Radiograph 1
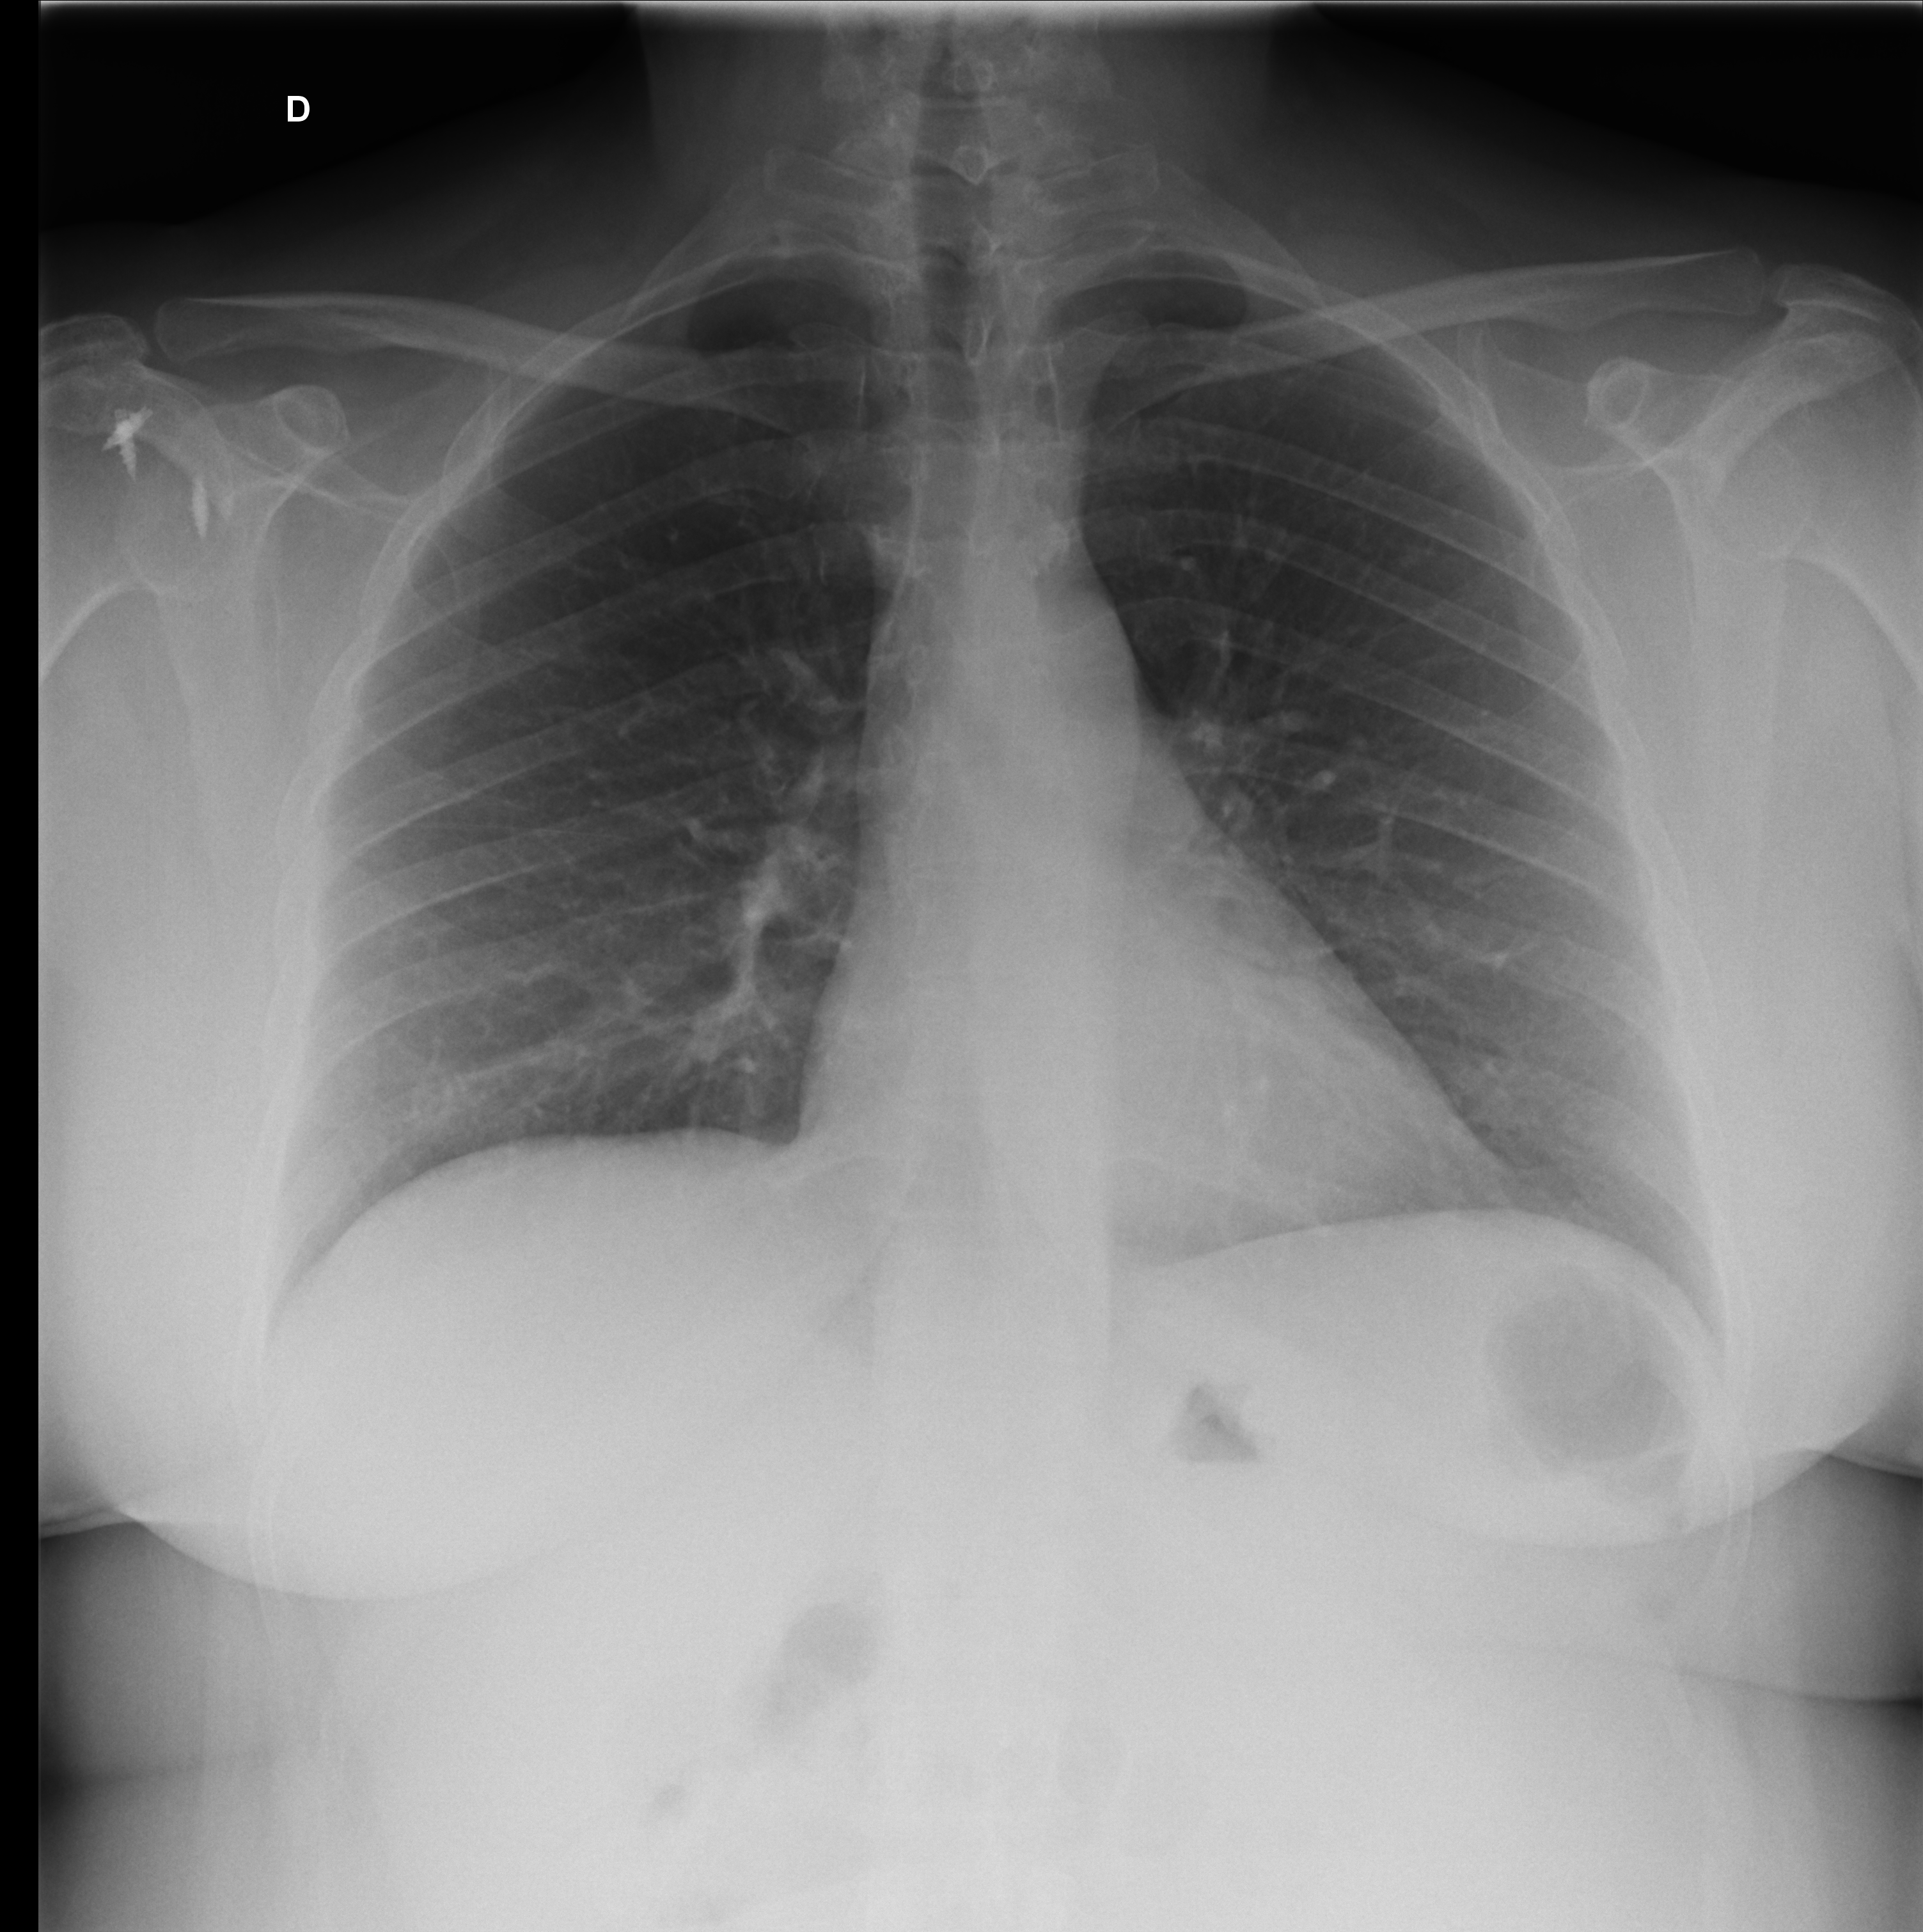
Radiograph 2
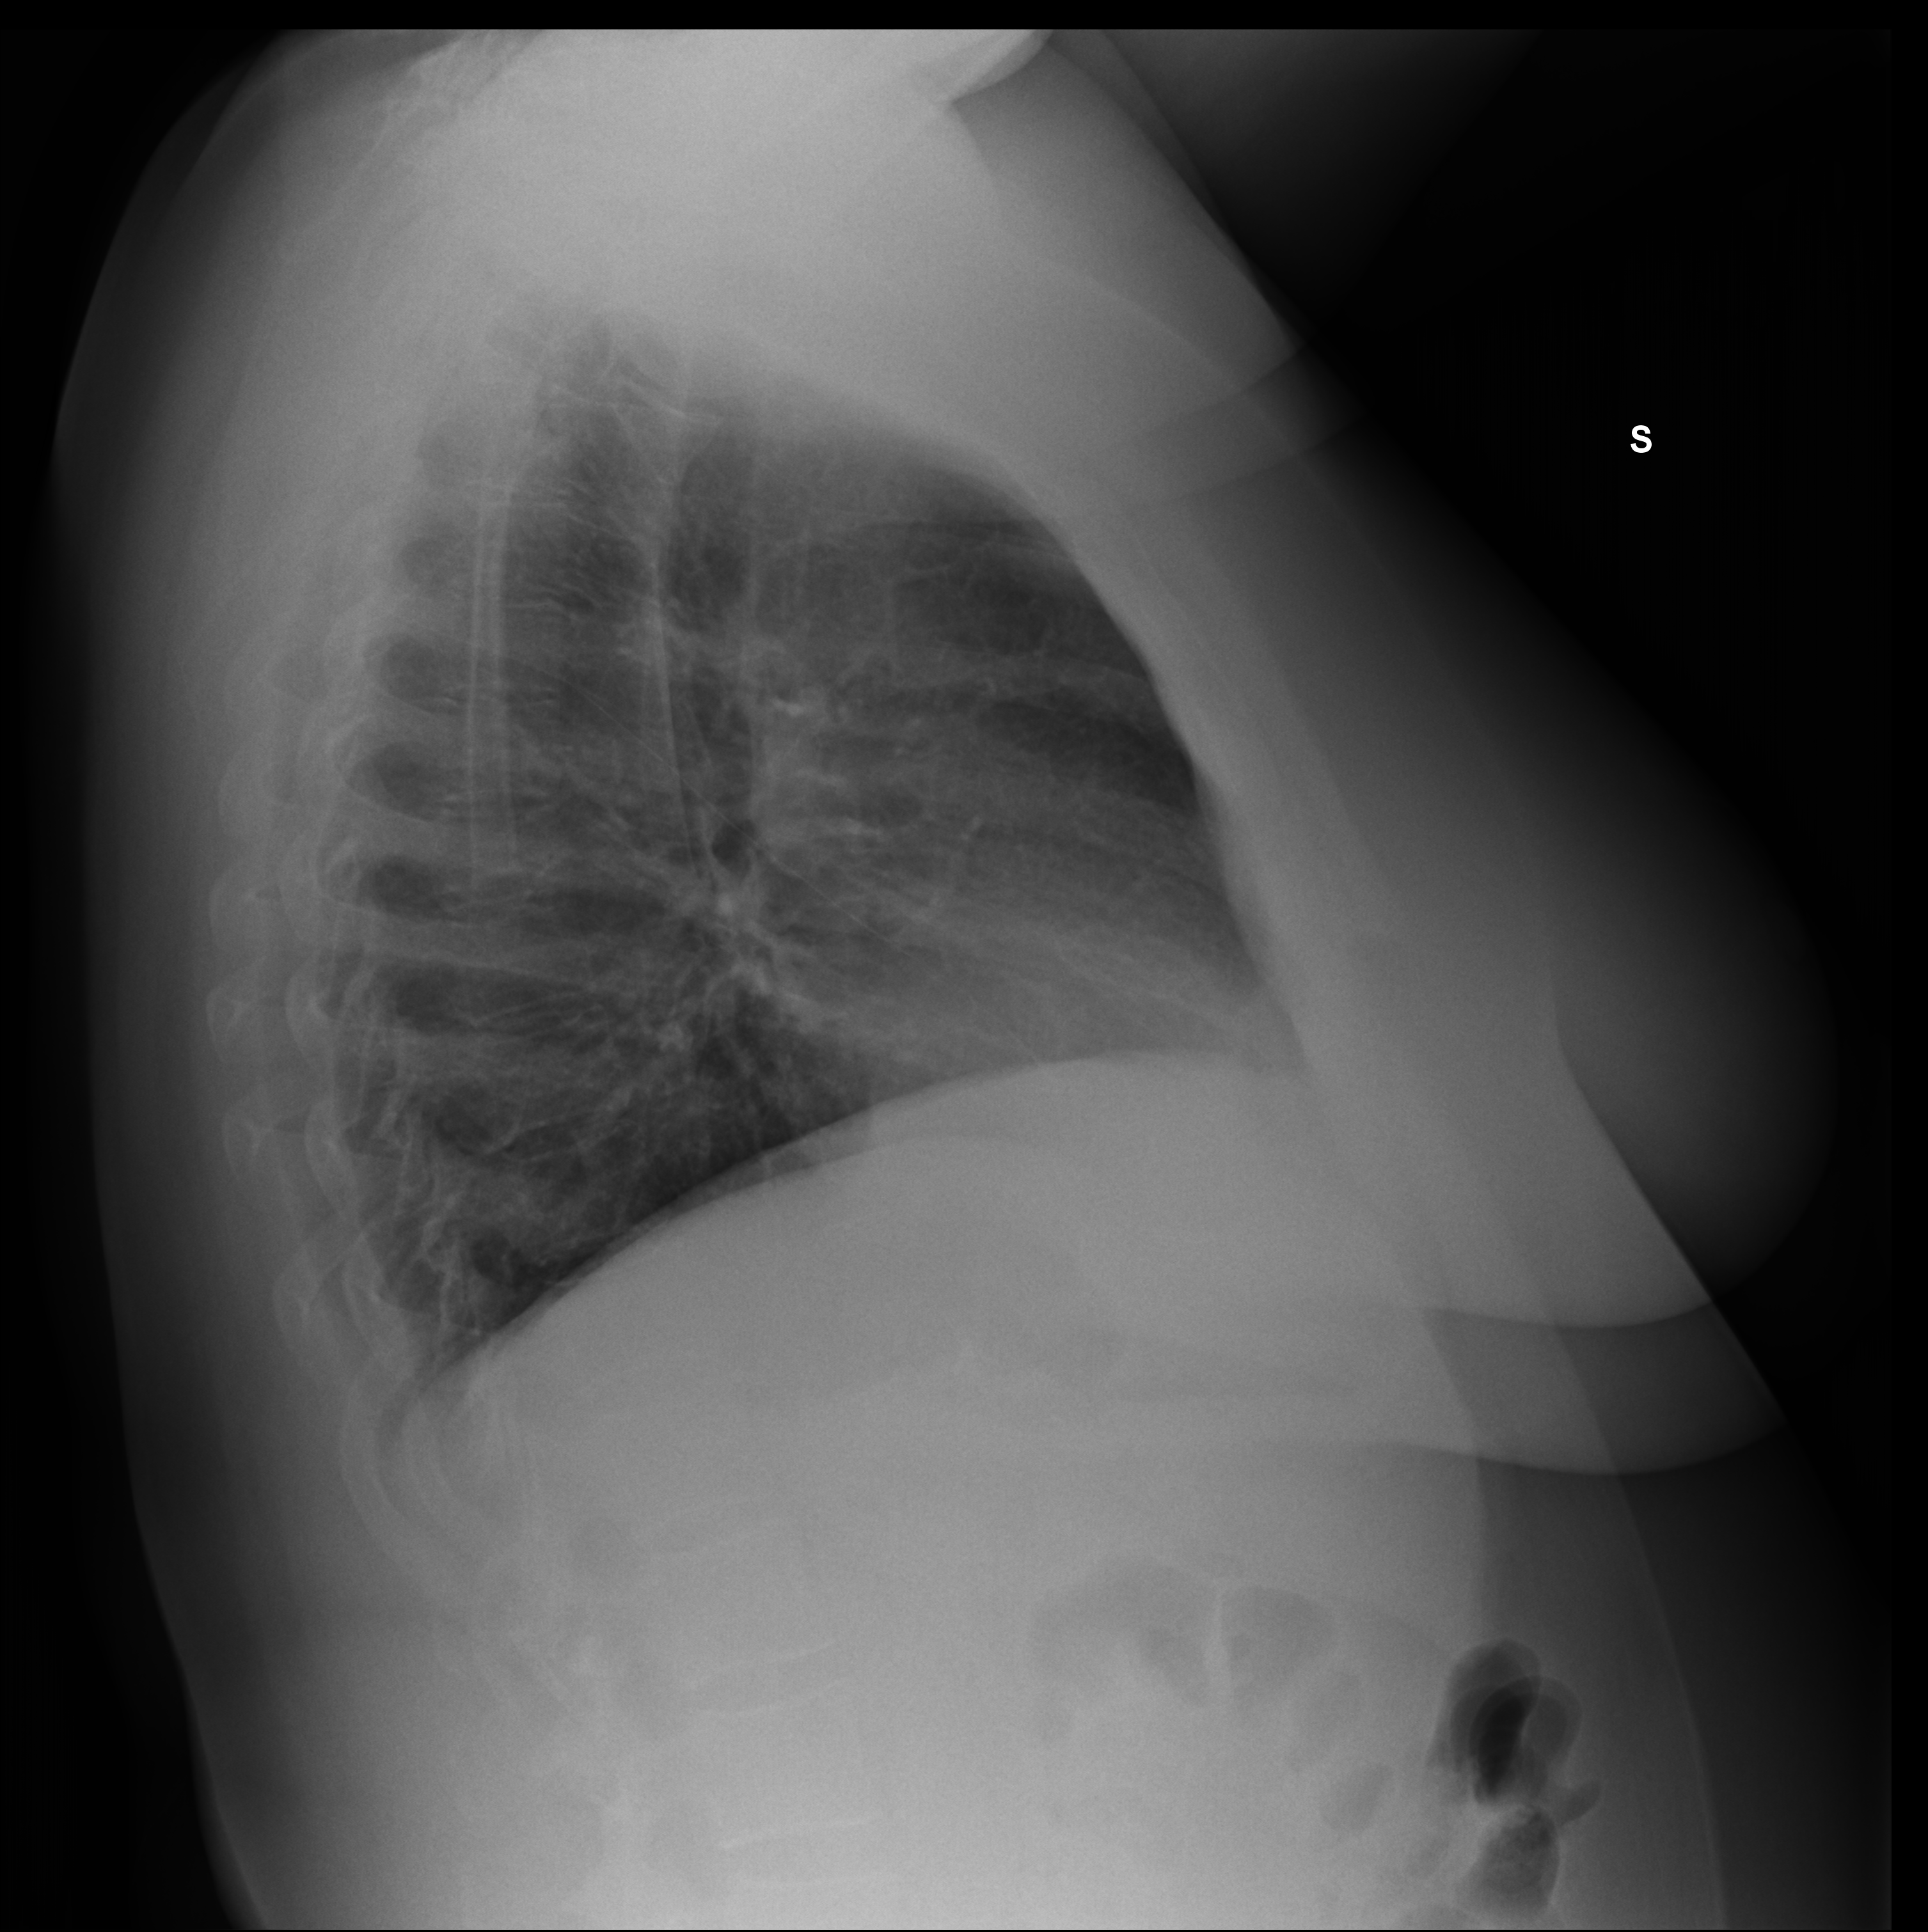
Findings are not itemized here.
Two chest films of the same patient: PA (Radiograph 1), lateral (Radiograph 2).
The nasopharyngeal swab was negative for SARS-CoV-2.
The examination was labelled as showing no apparent lung abnormality.